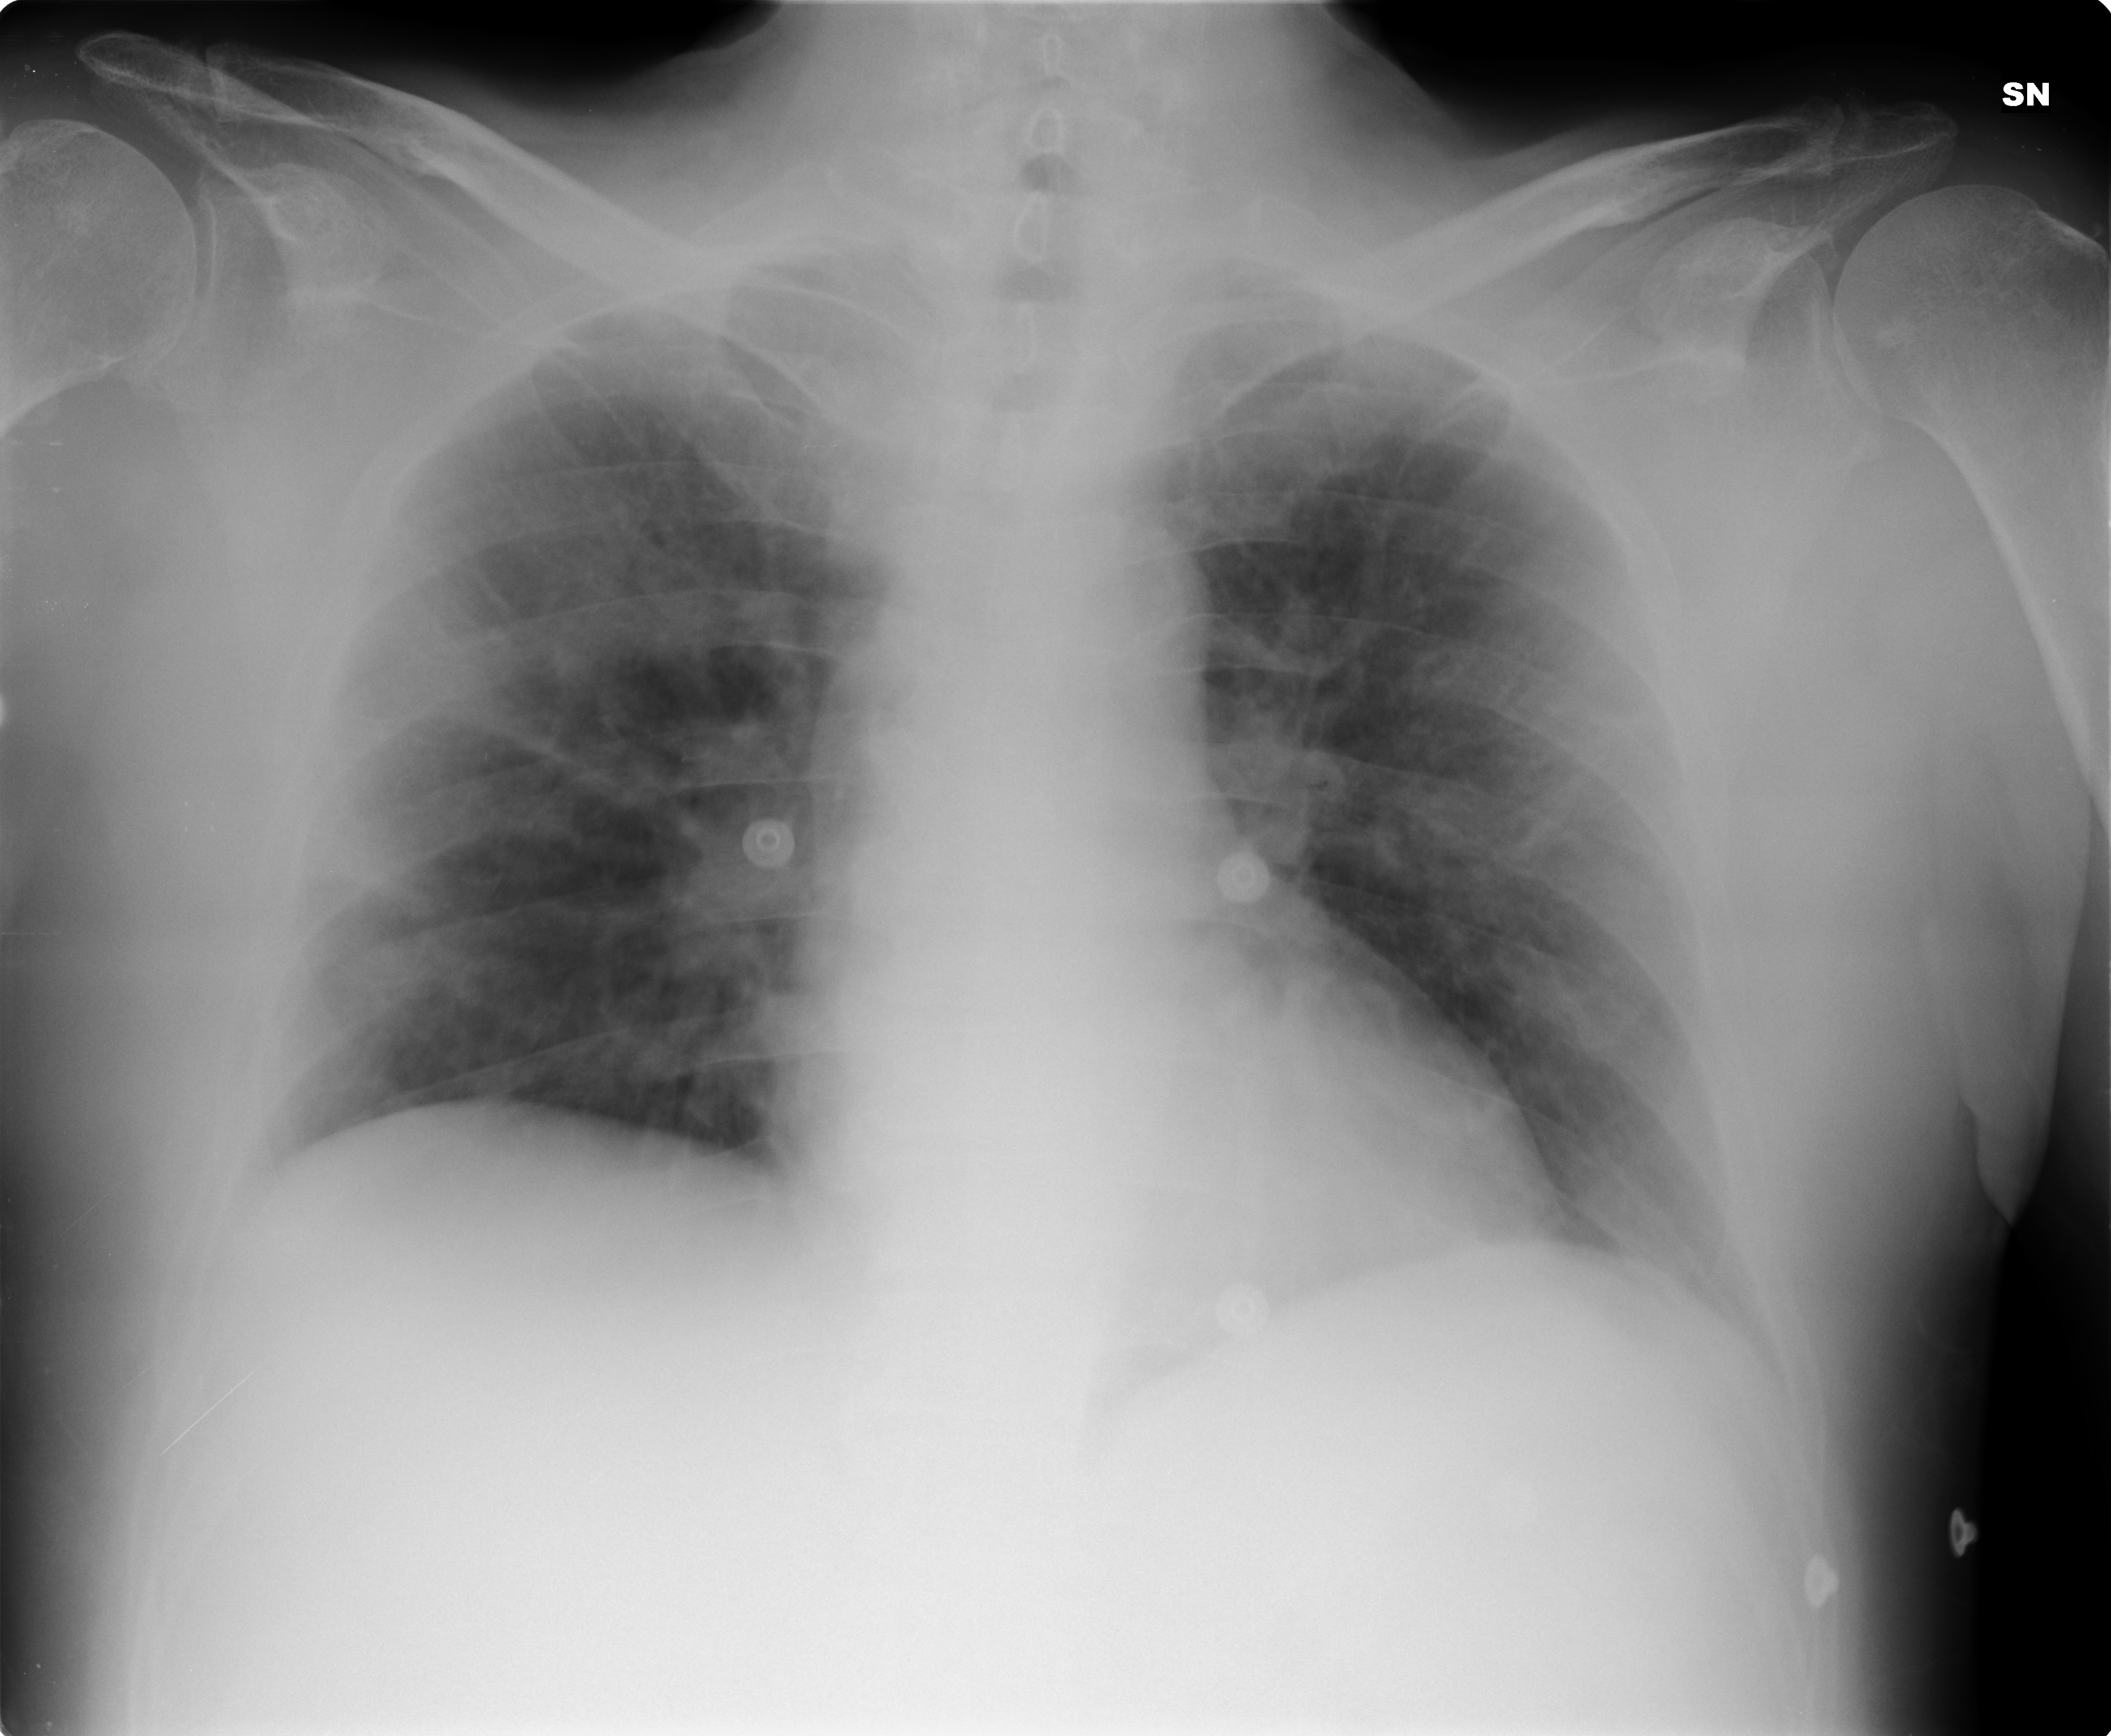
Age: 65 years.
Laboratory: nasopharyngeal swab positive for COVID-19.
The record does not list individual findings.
Study: CXR
Patient sex: male
Radiologists' label: abnormal (finding recorded)